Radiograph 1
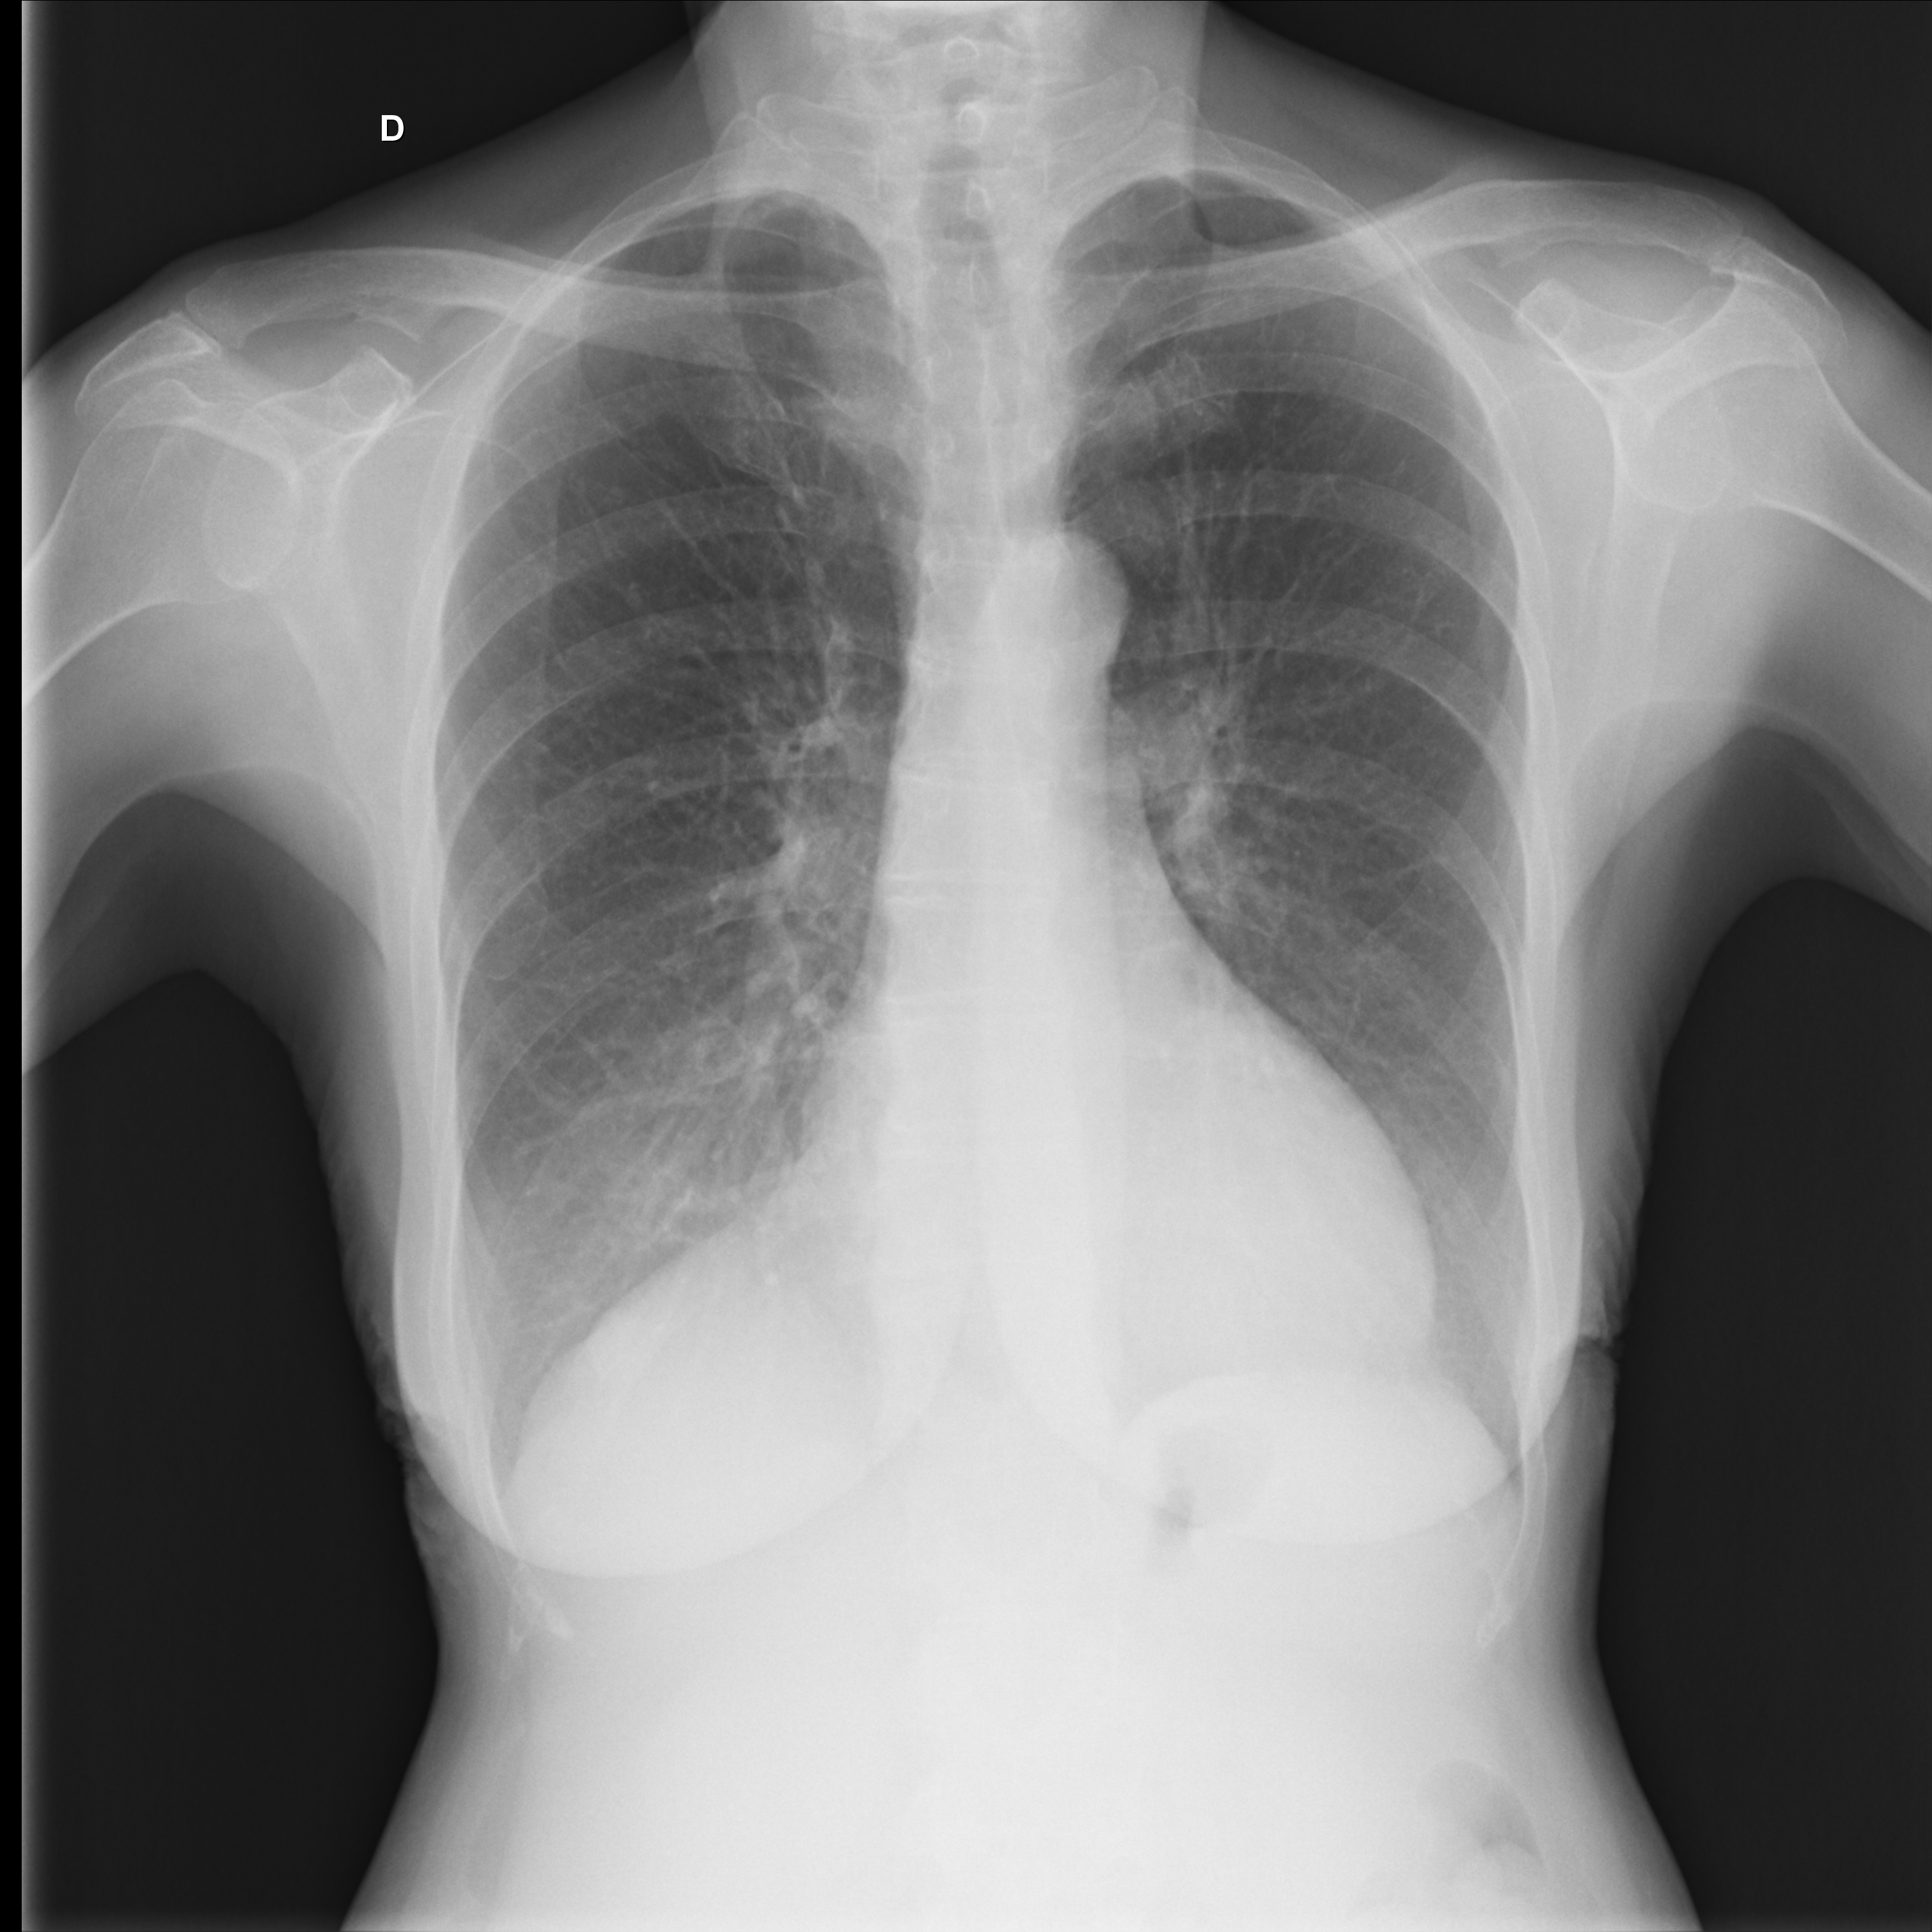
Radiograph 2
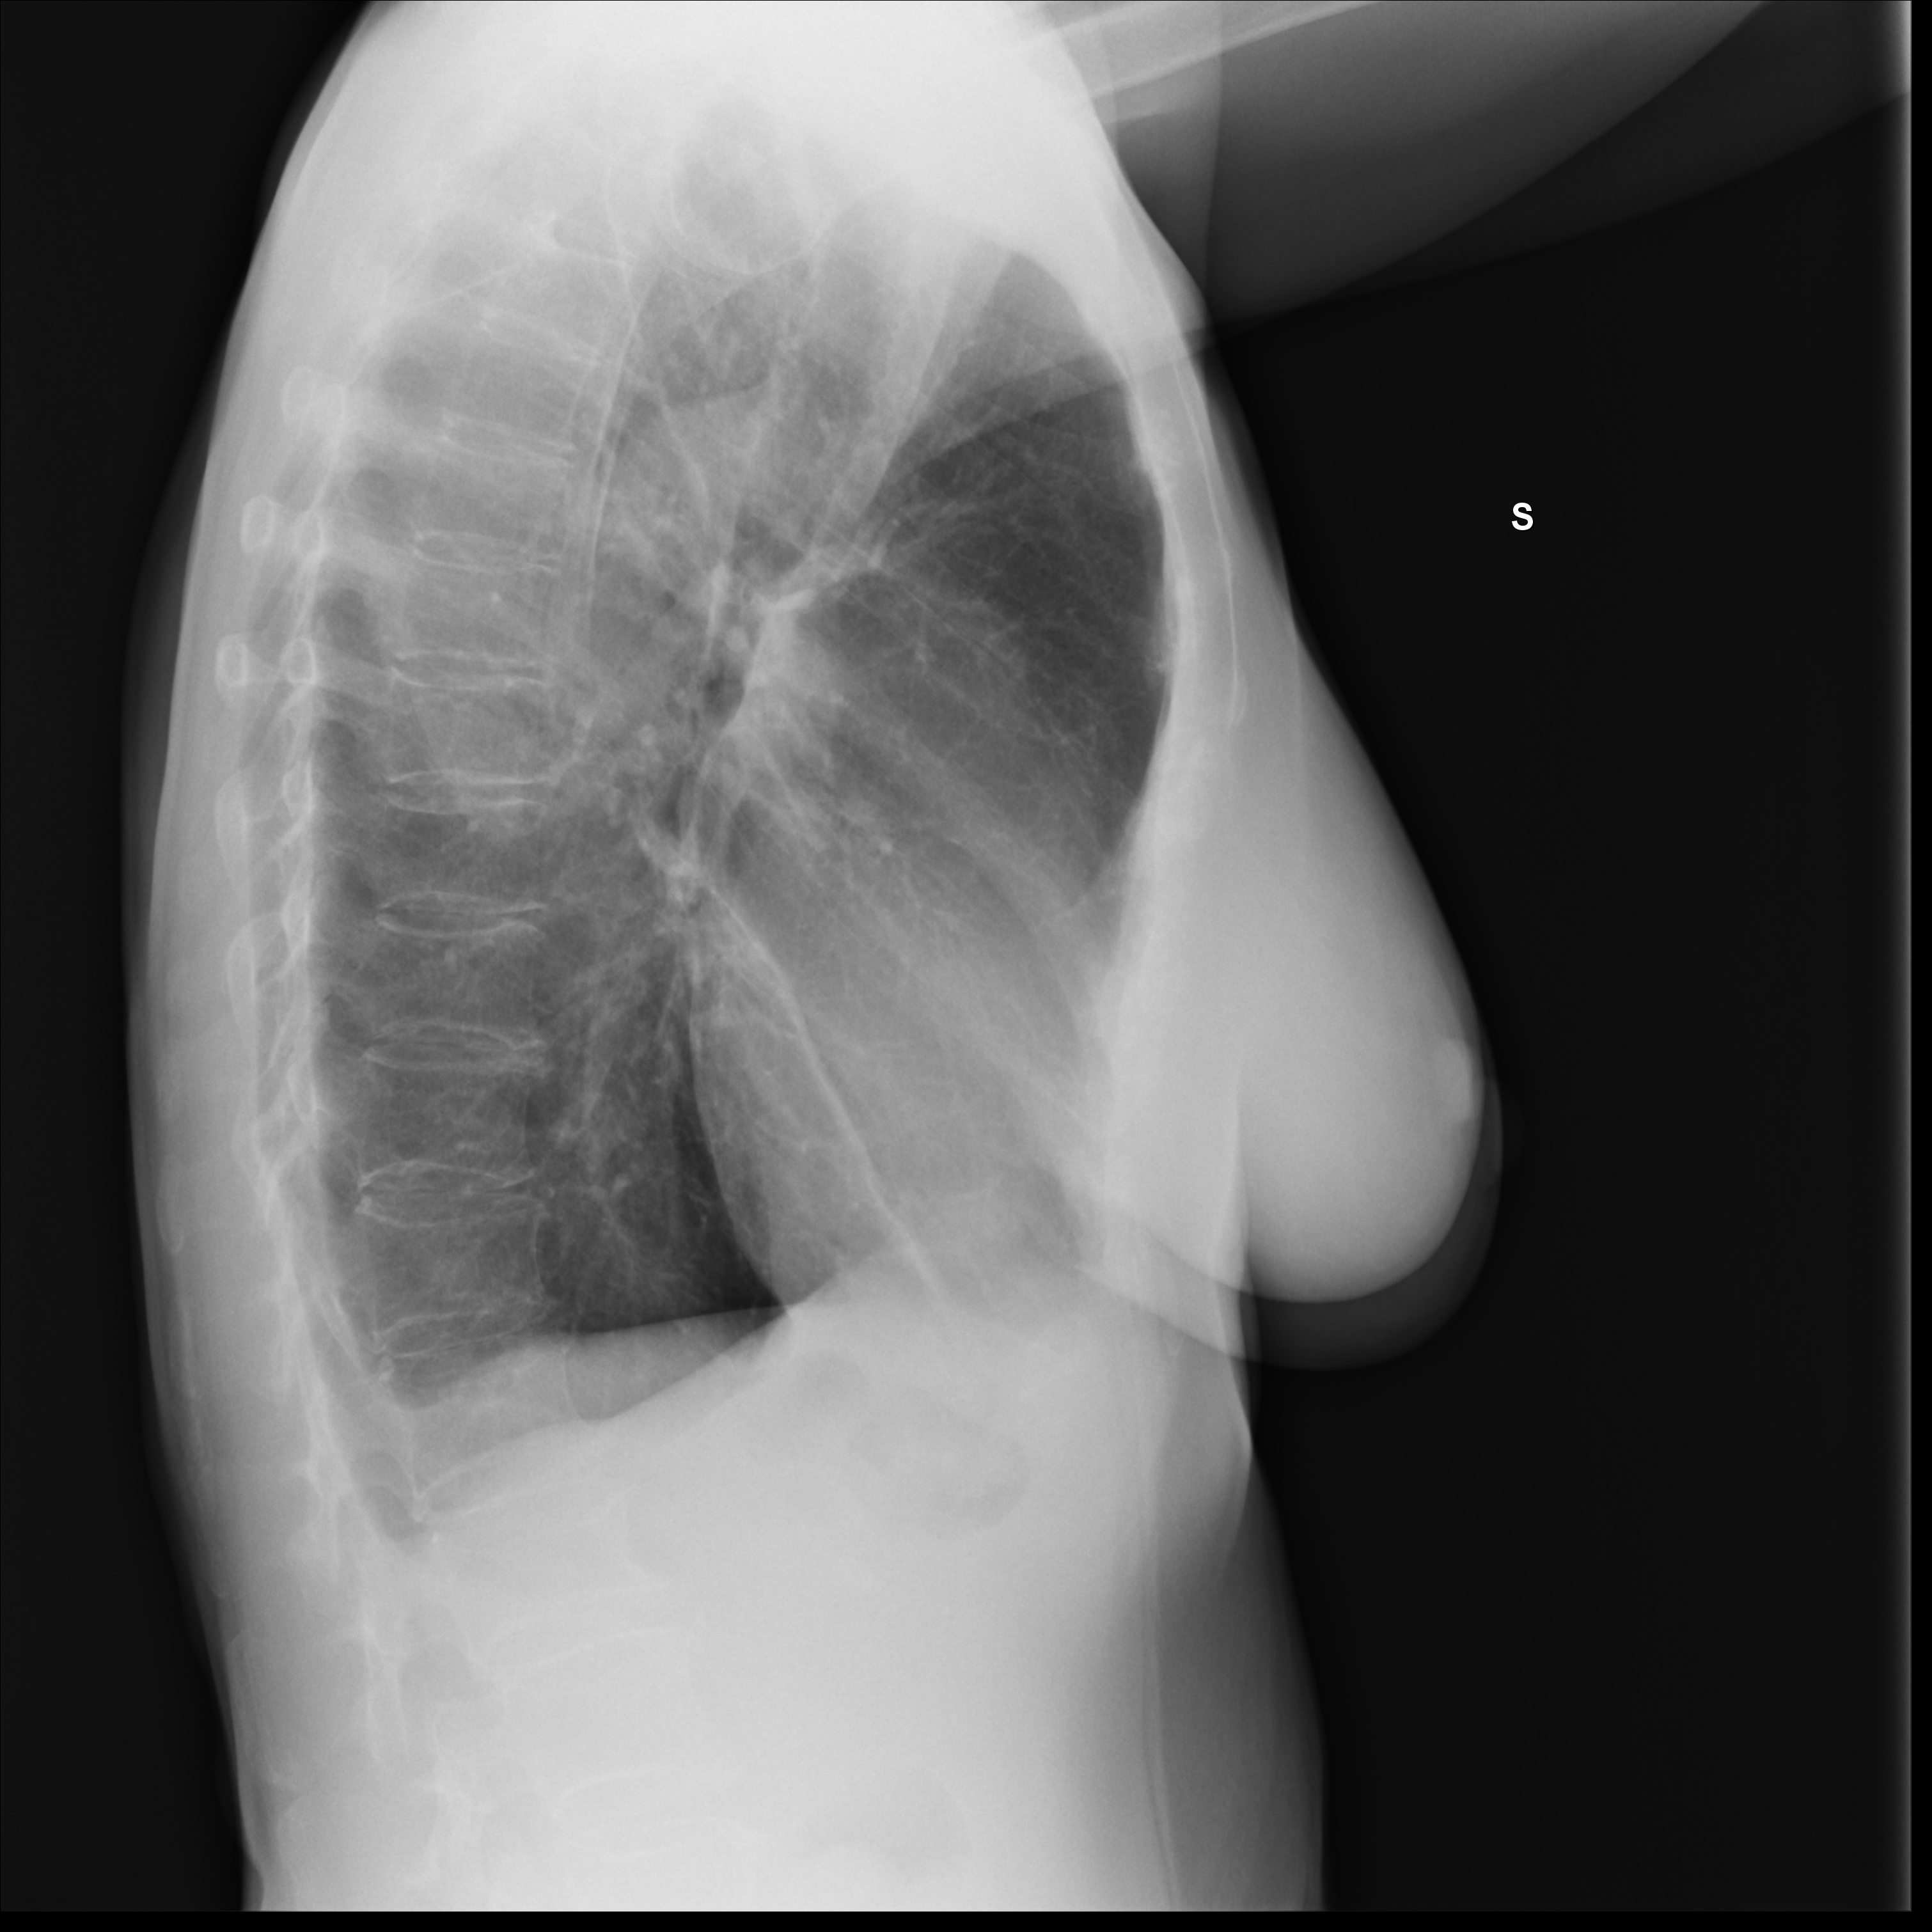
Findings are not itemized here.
{
  "study": "chest radiograph",
  "view": "PA (Radiograph 1), lateral (Radiograph 2)",
  "sars_cov_2_swab": "negative",
  "finding_label": "no apparent lung abnormality"
}